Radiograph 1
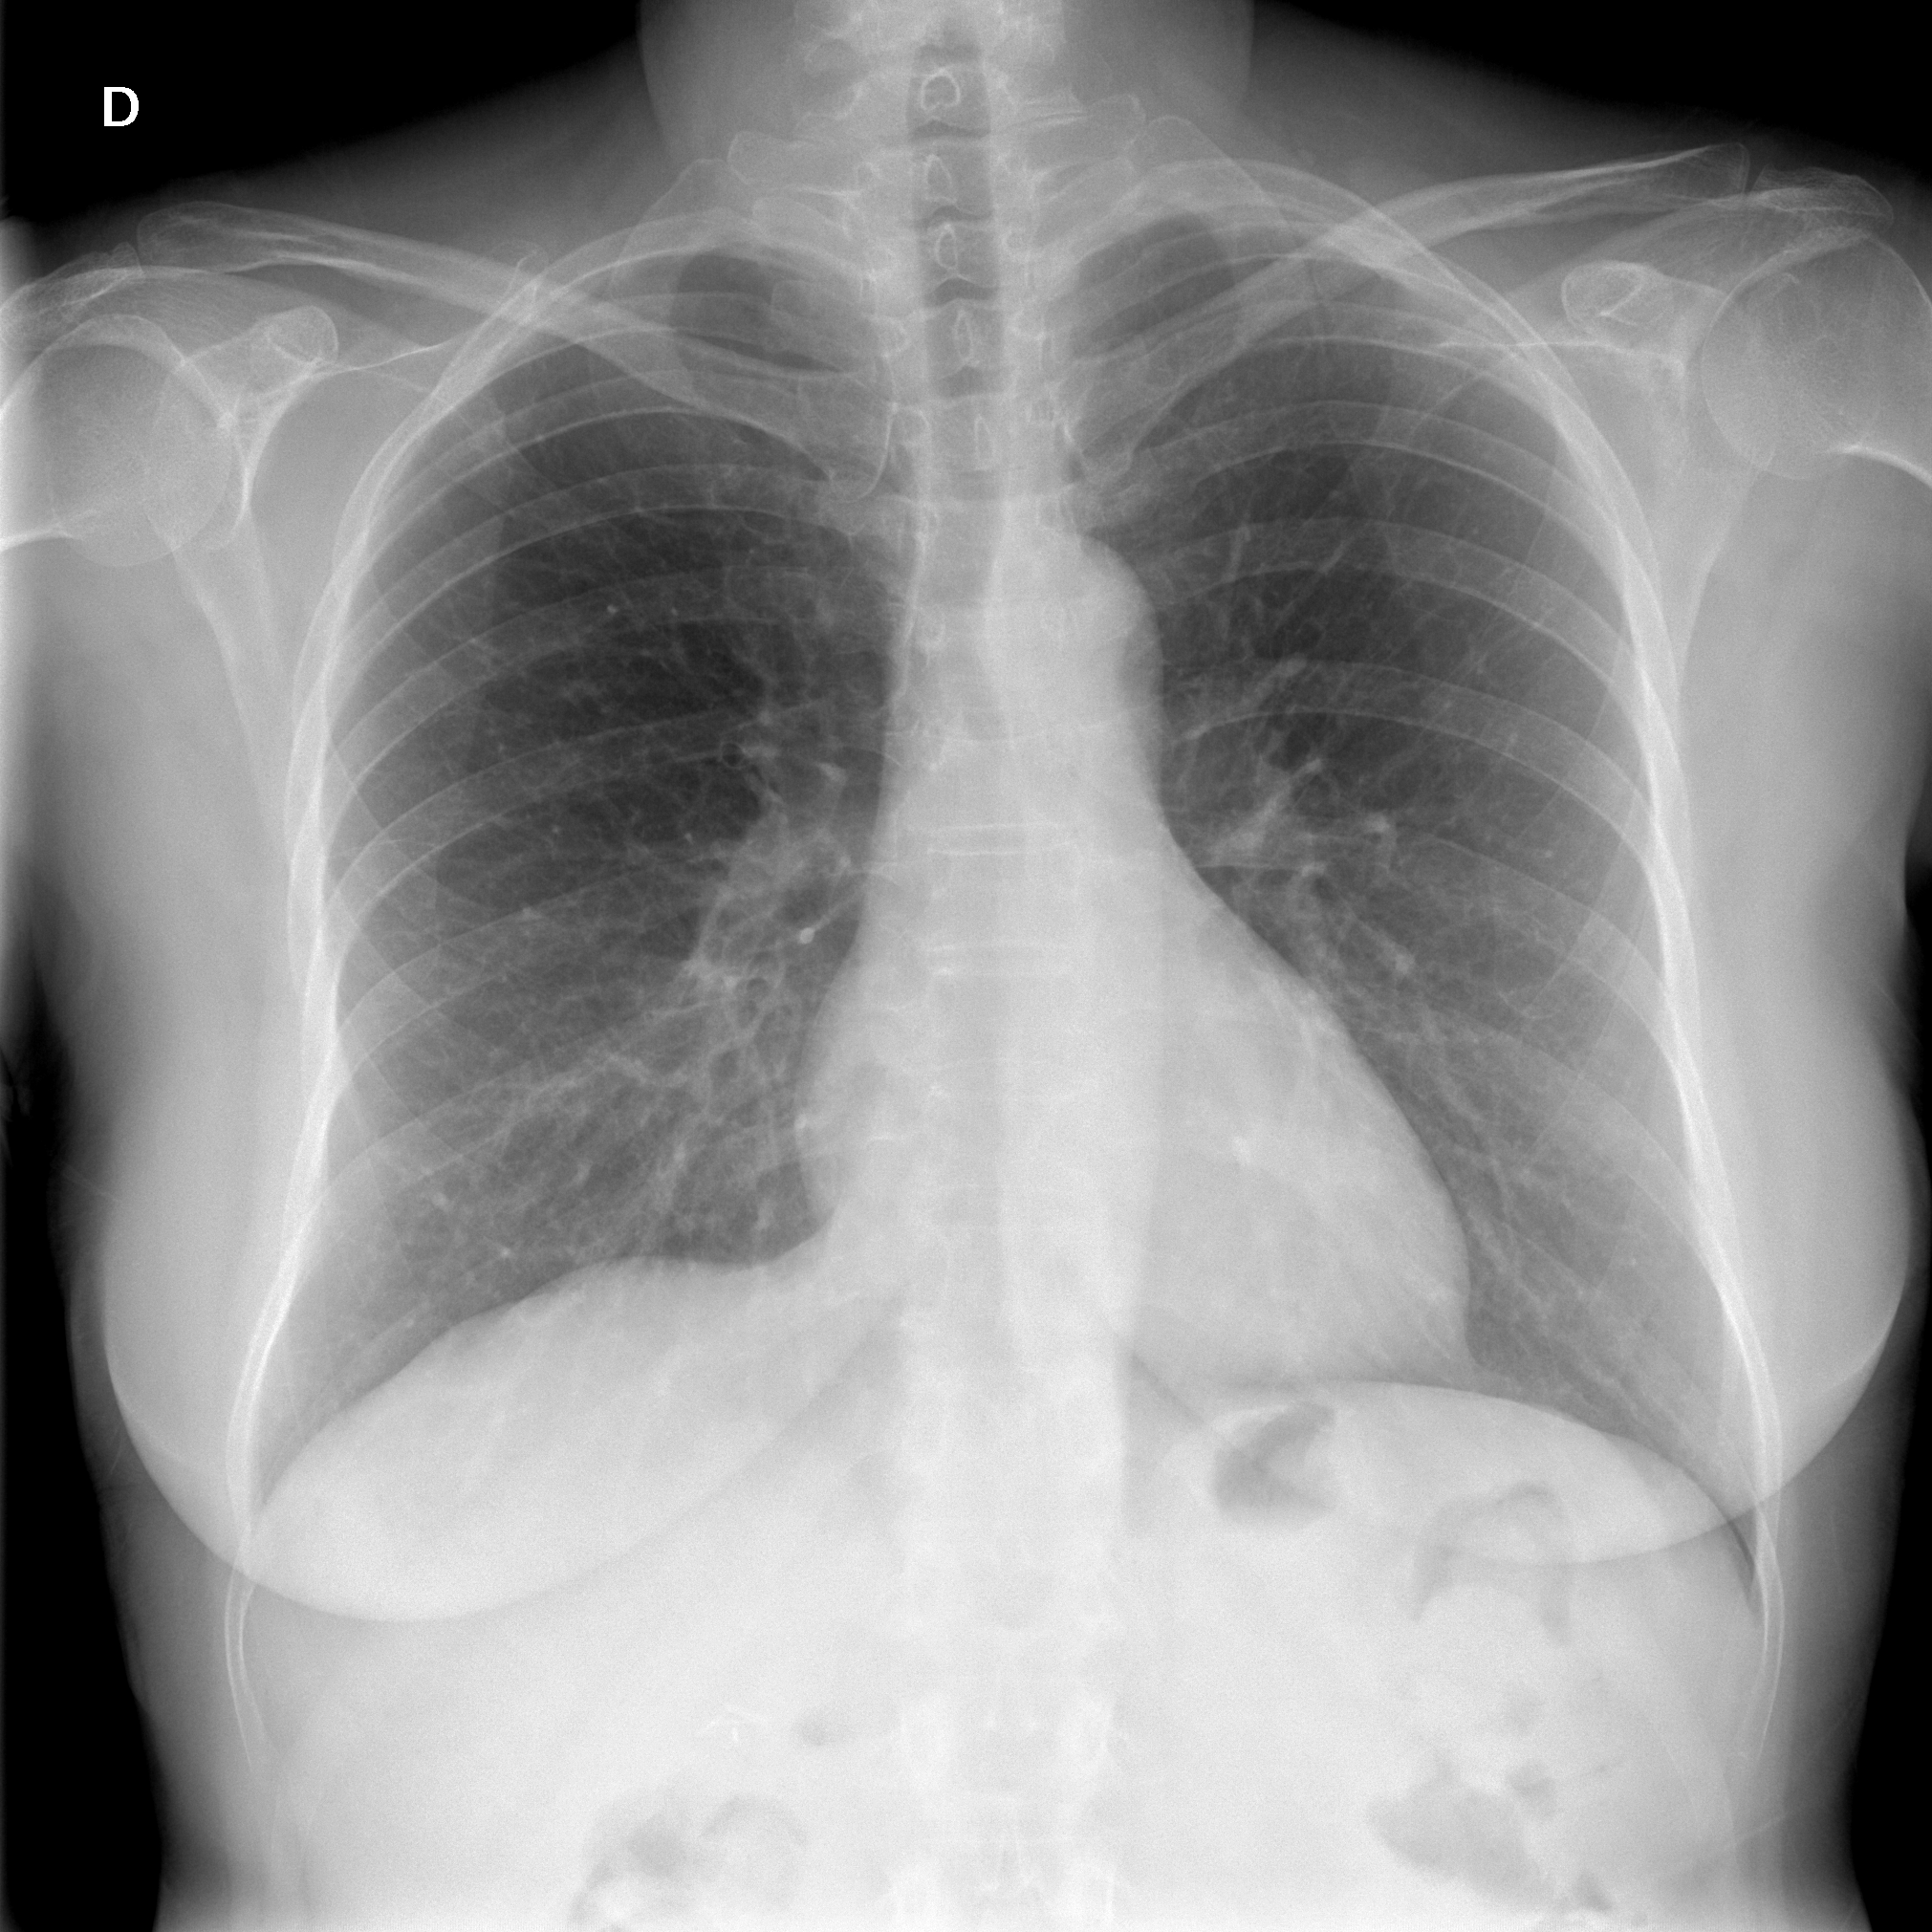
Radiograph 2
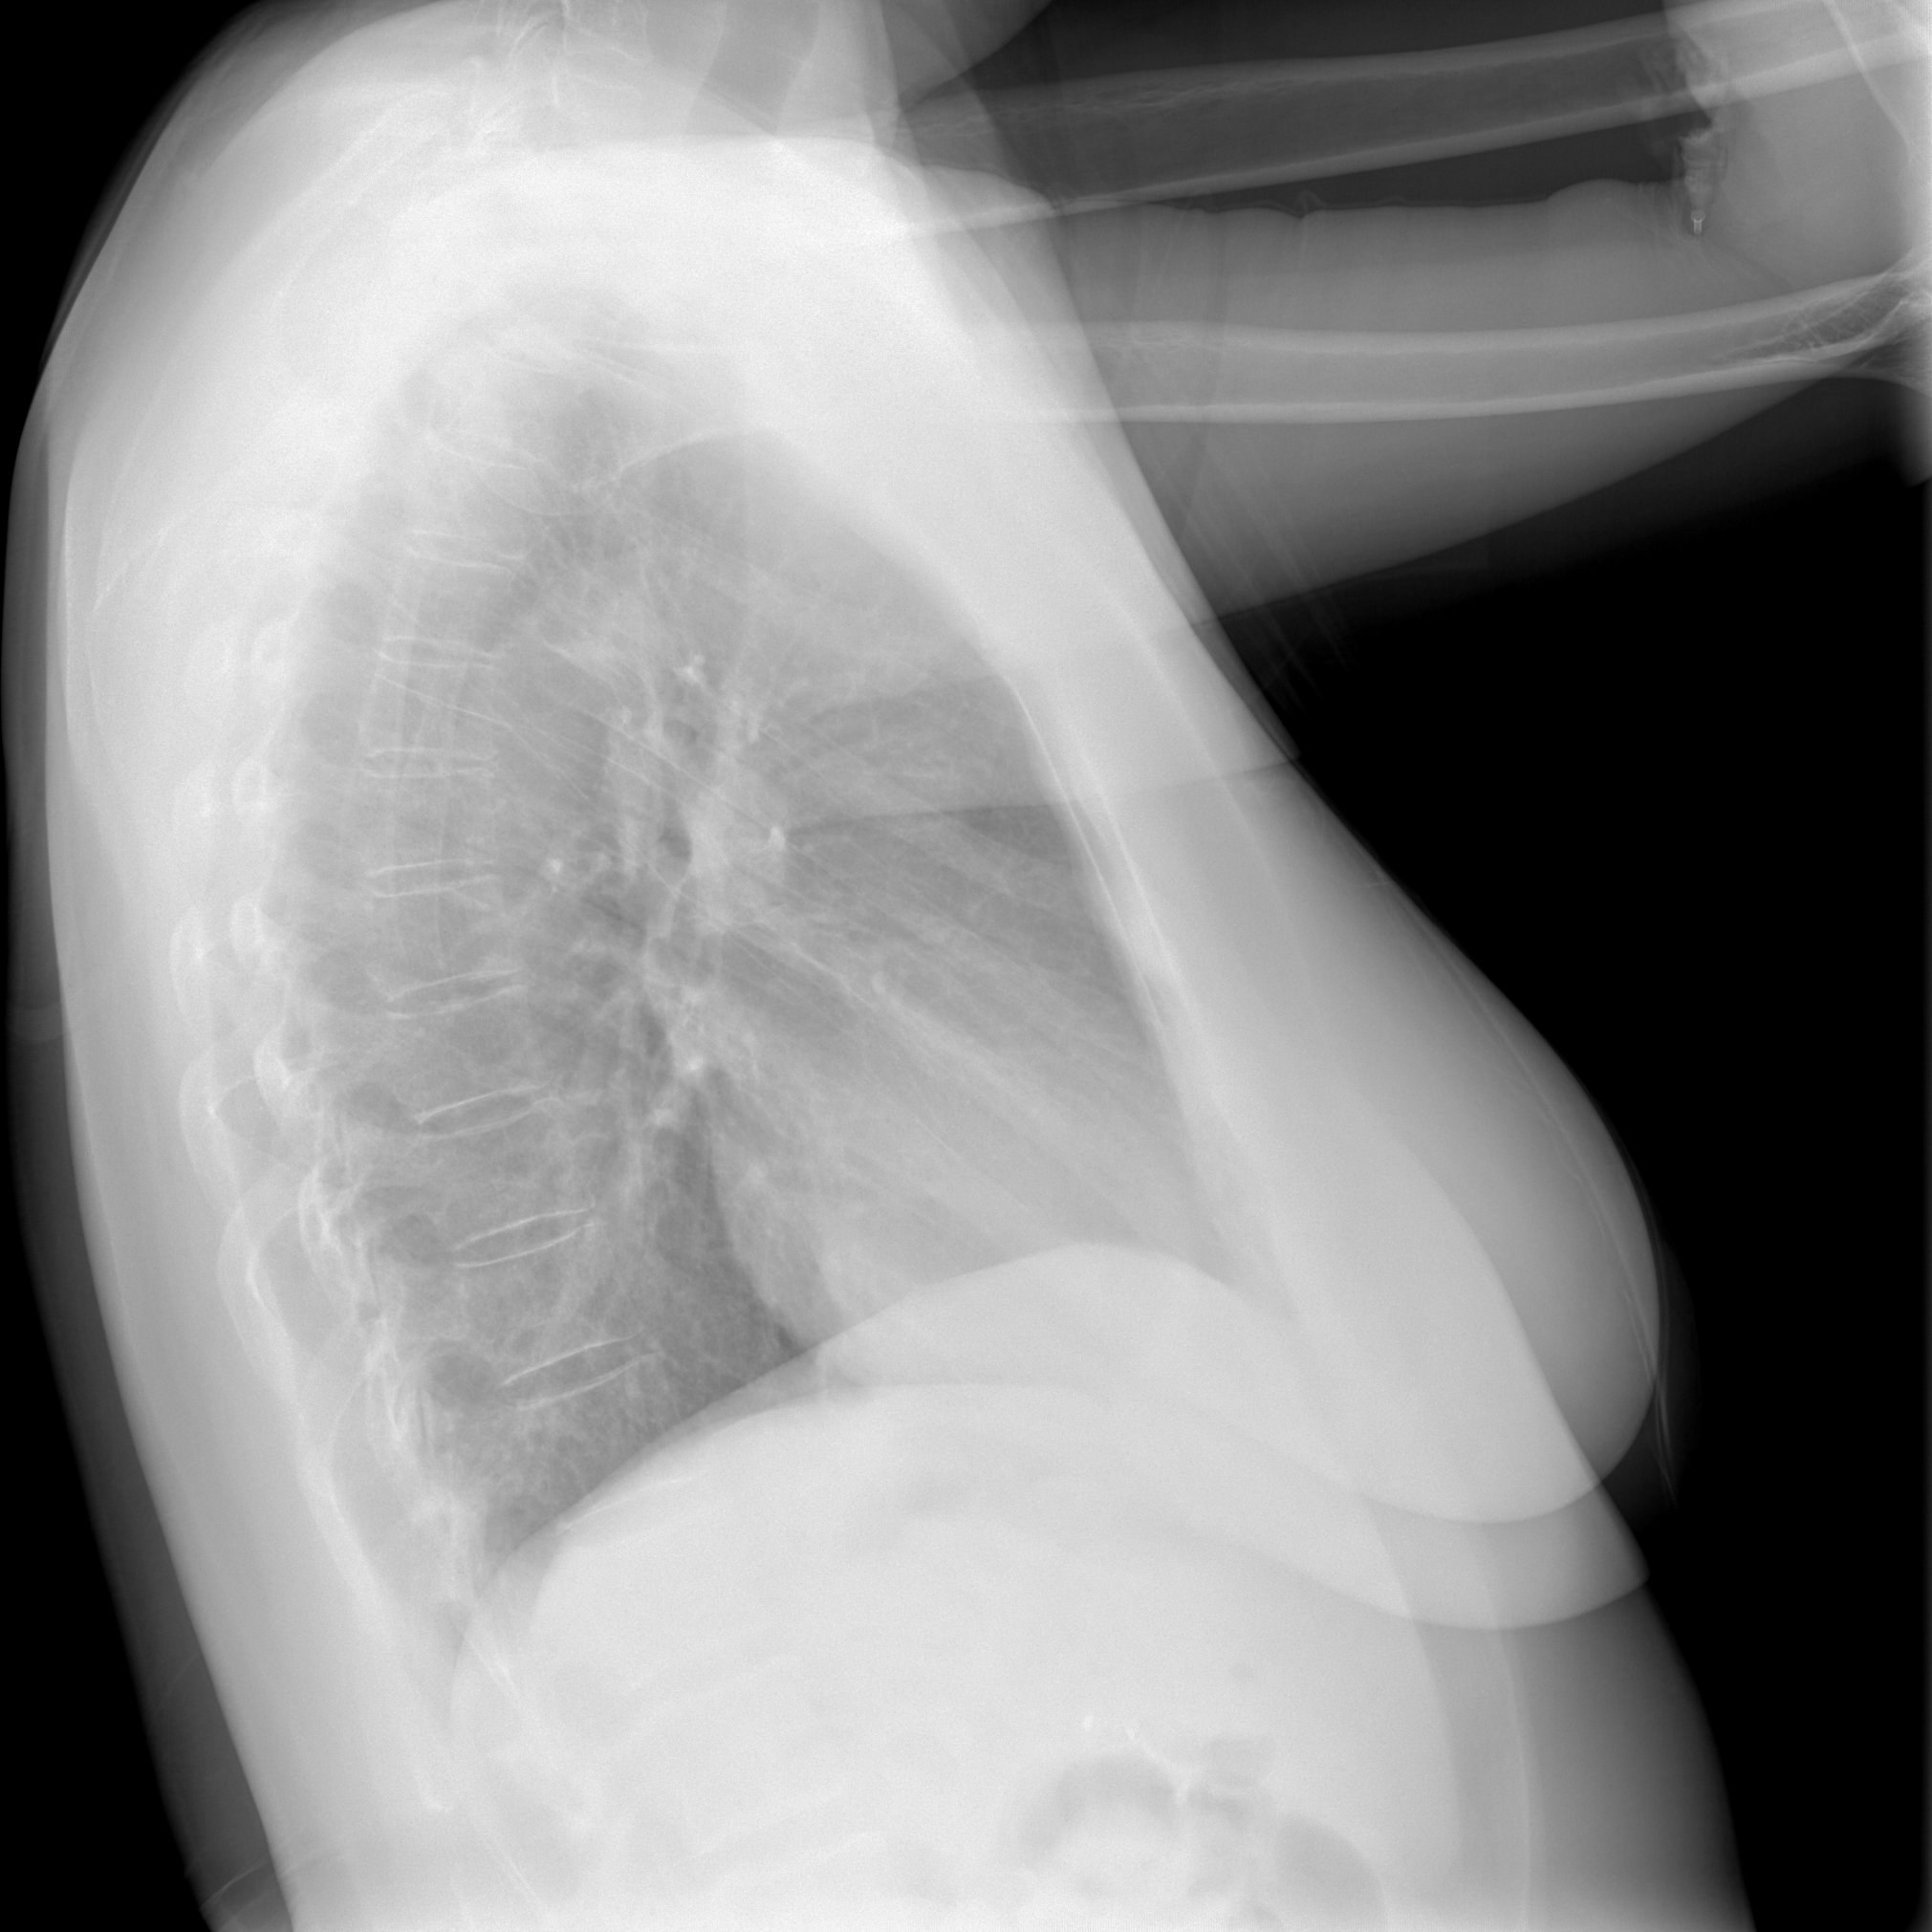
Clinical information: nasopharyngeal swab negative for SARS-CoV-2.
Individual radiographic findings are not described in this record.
Two chest films of the same patient: PA (Radiograph 1), lateral (Radiograph 2).
No apparent lung abnormality was recorded.